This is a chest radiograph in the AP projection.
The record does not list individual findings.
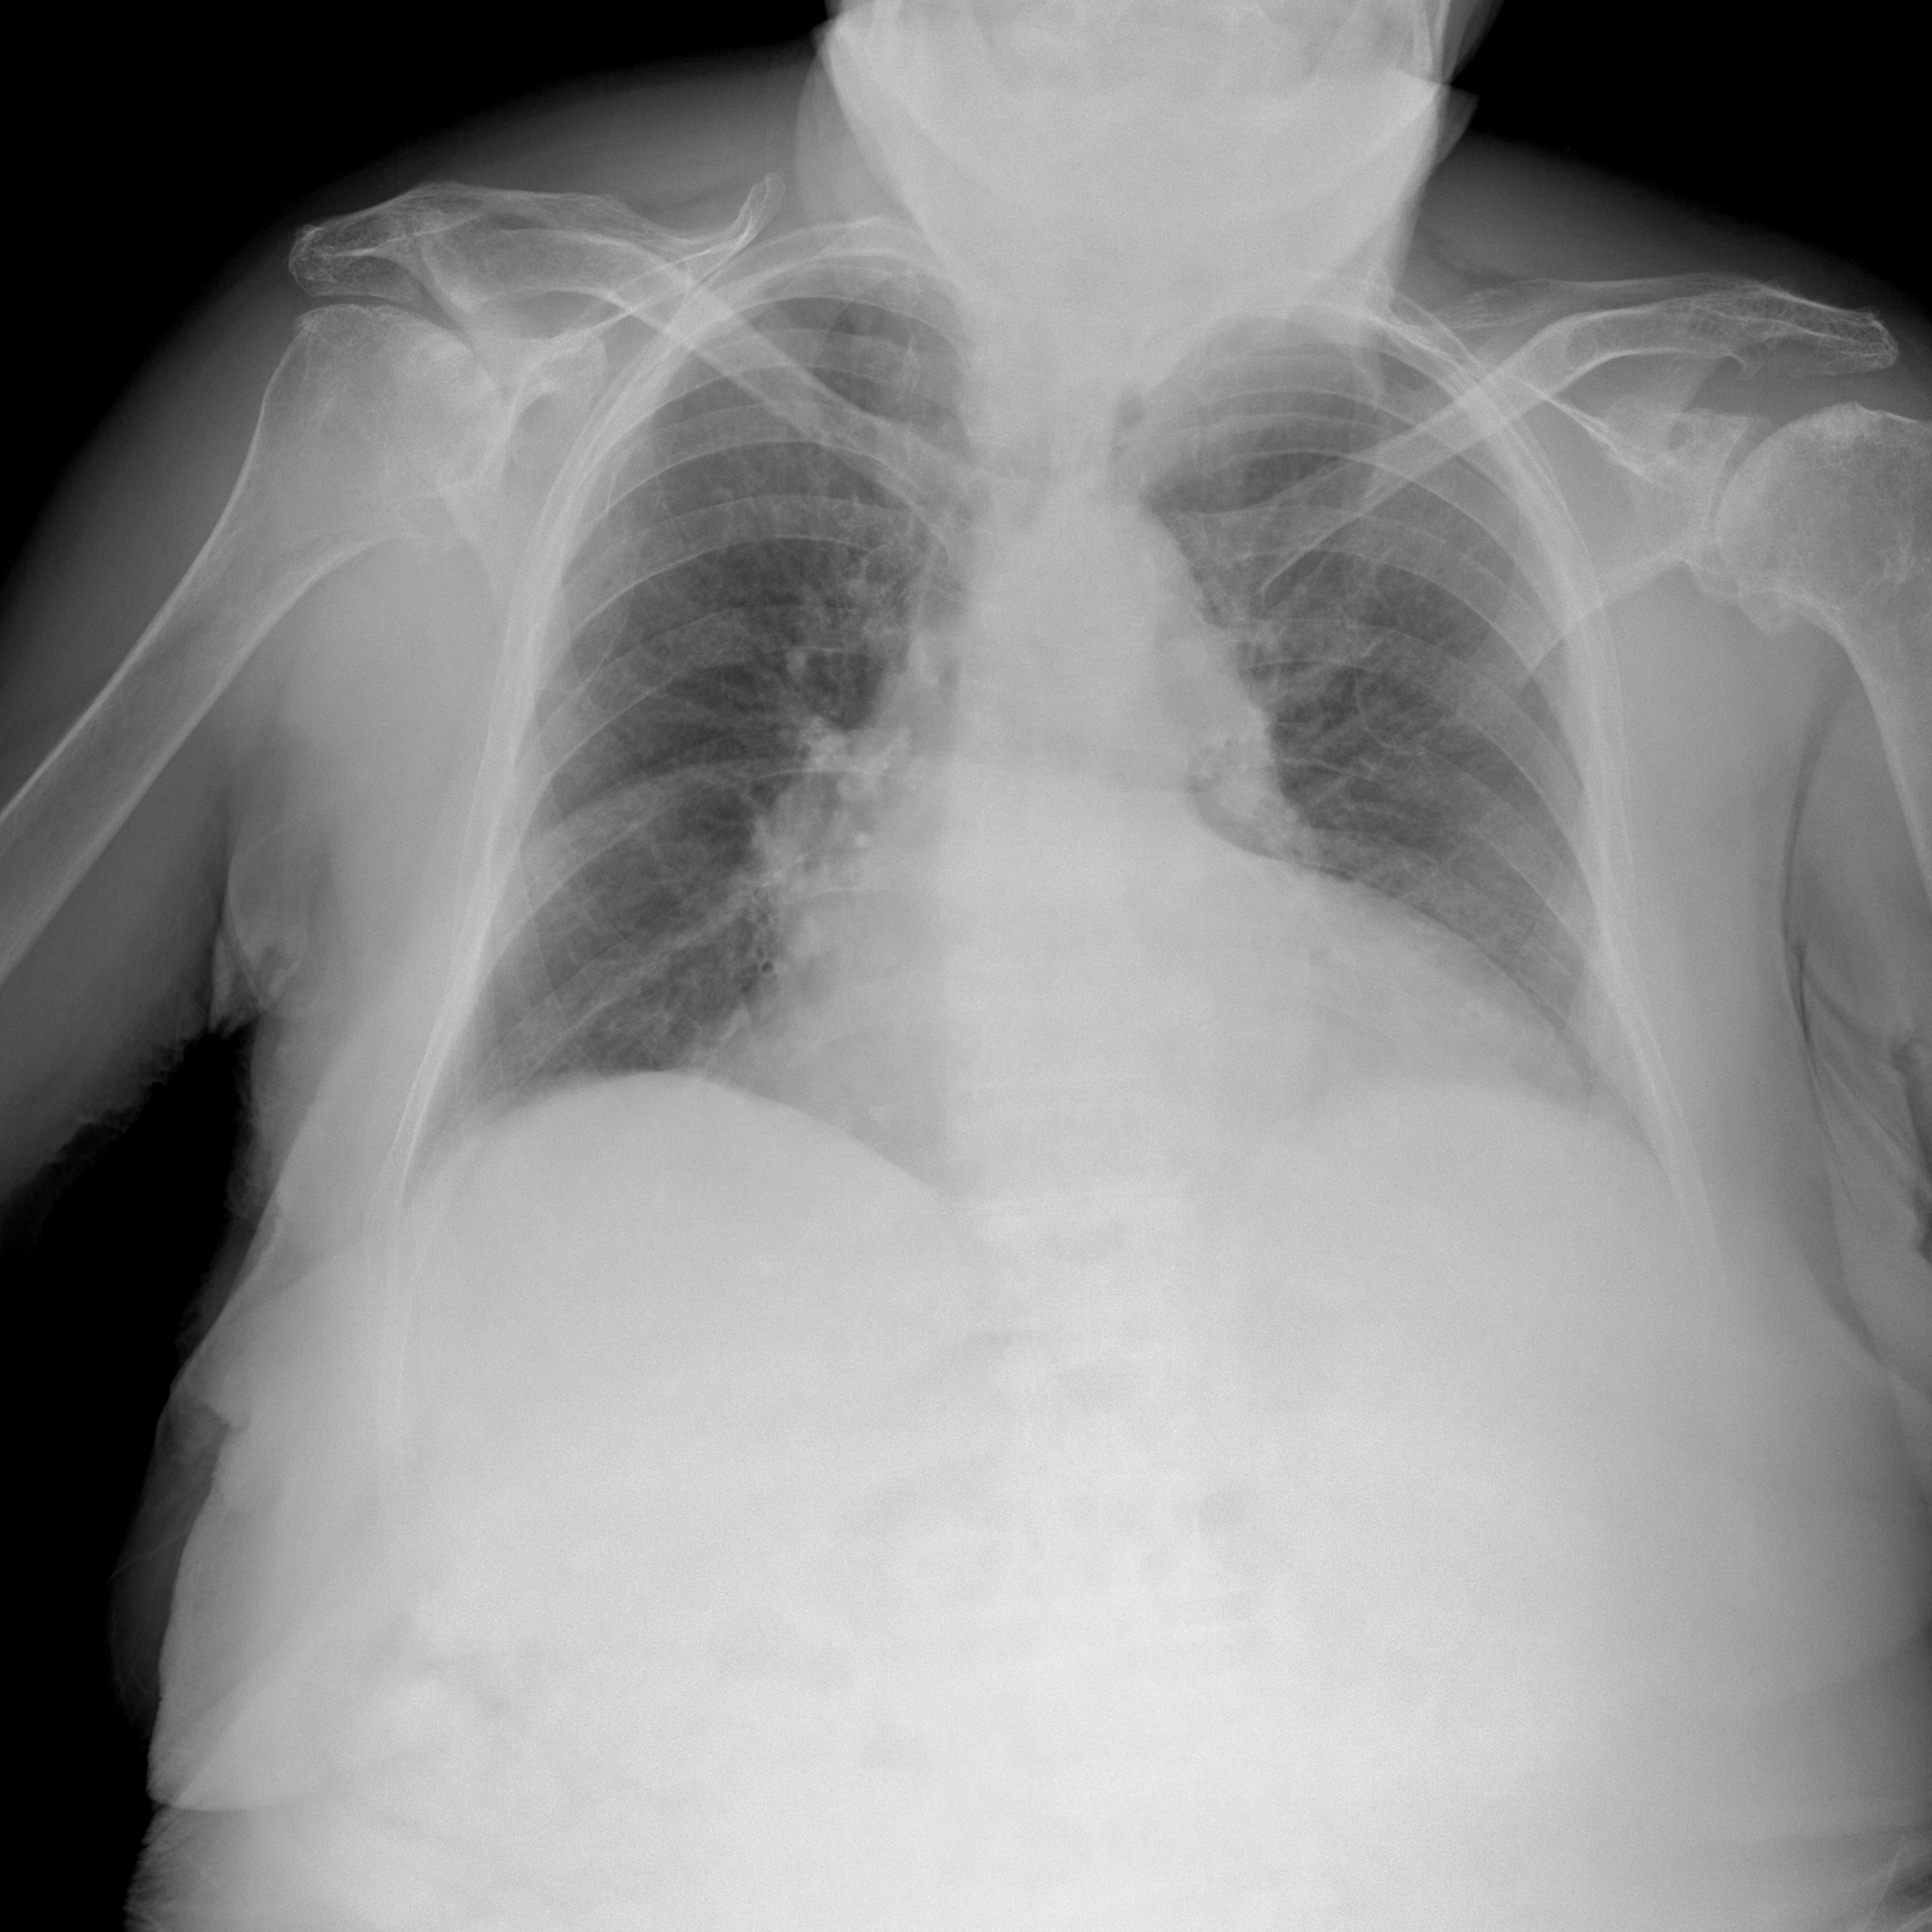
Laboratory testing of a nasopharyngeal swab was negative for SARS-CoV-2.
No apparent lung pathology was recorded.